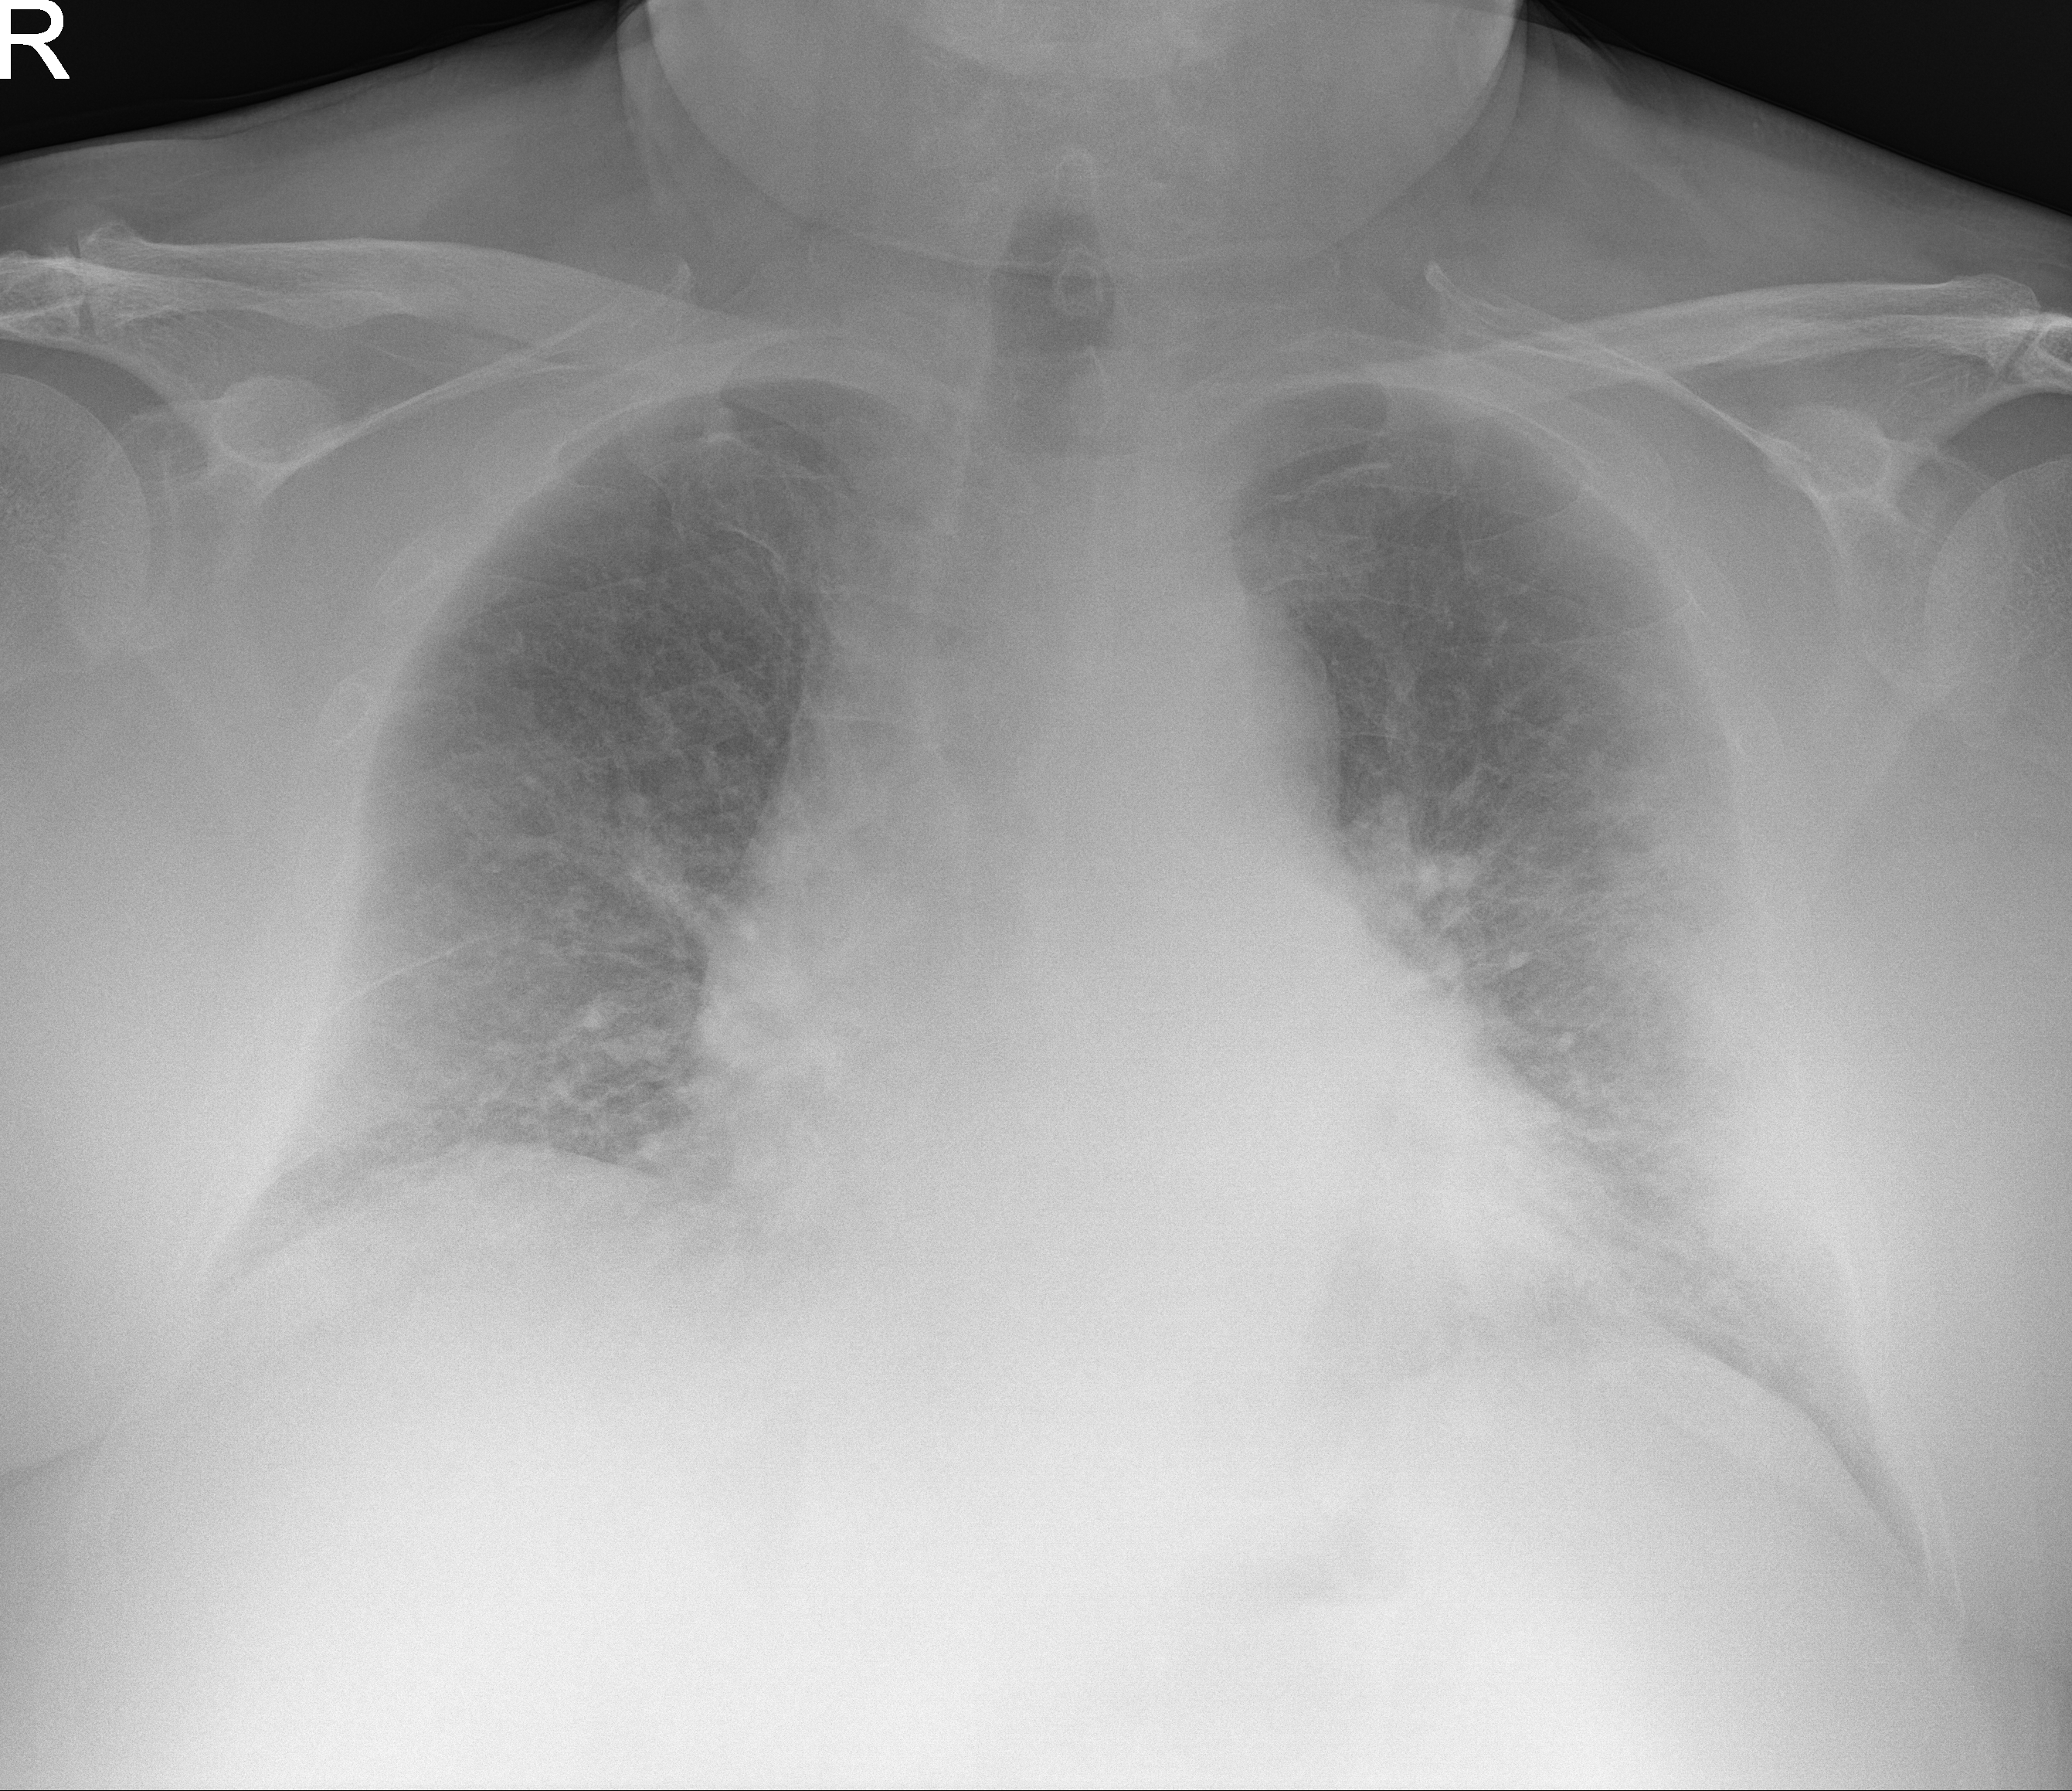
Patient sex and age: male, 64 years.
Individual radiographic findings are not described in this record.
Radiograph of the thorax.
The patient tested positive for COVID-19 on a nasopharyngeal swab.